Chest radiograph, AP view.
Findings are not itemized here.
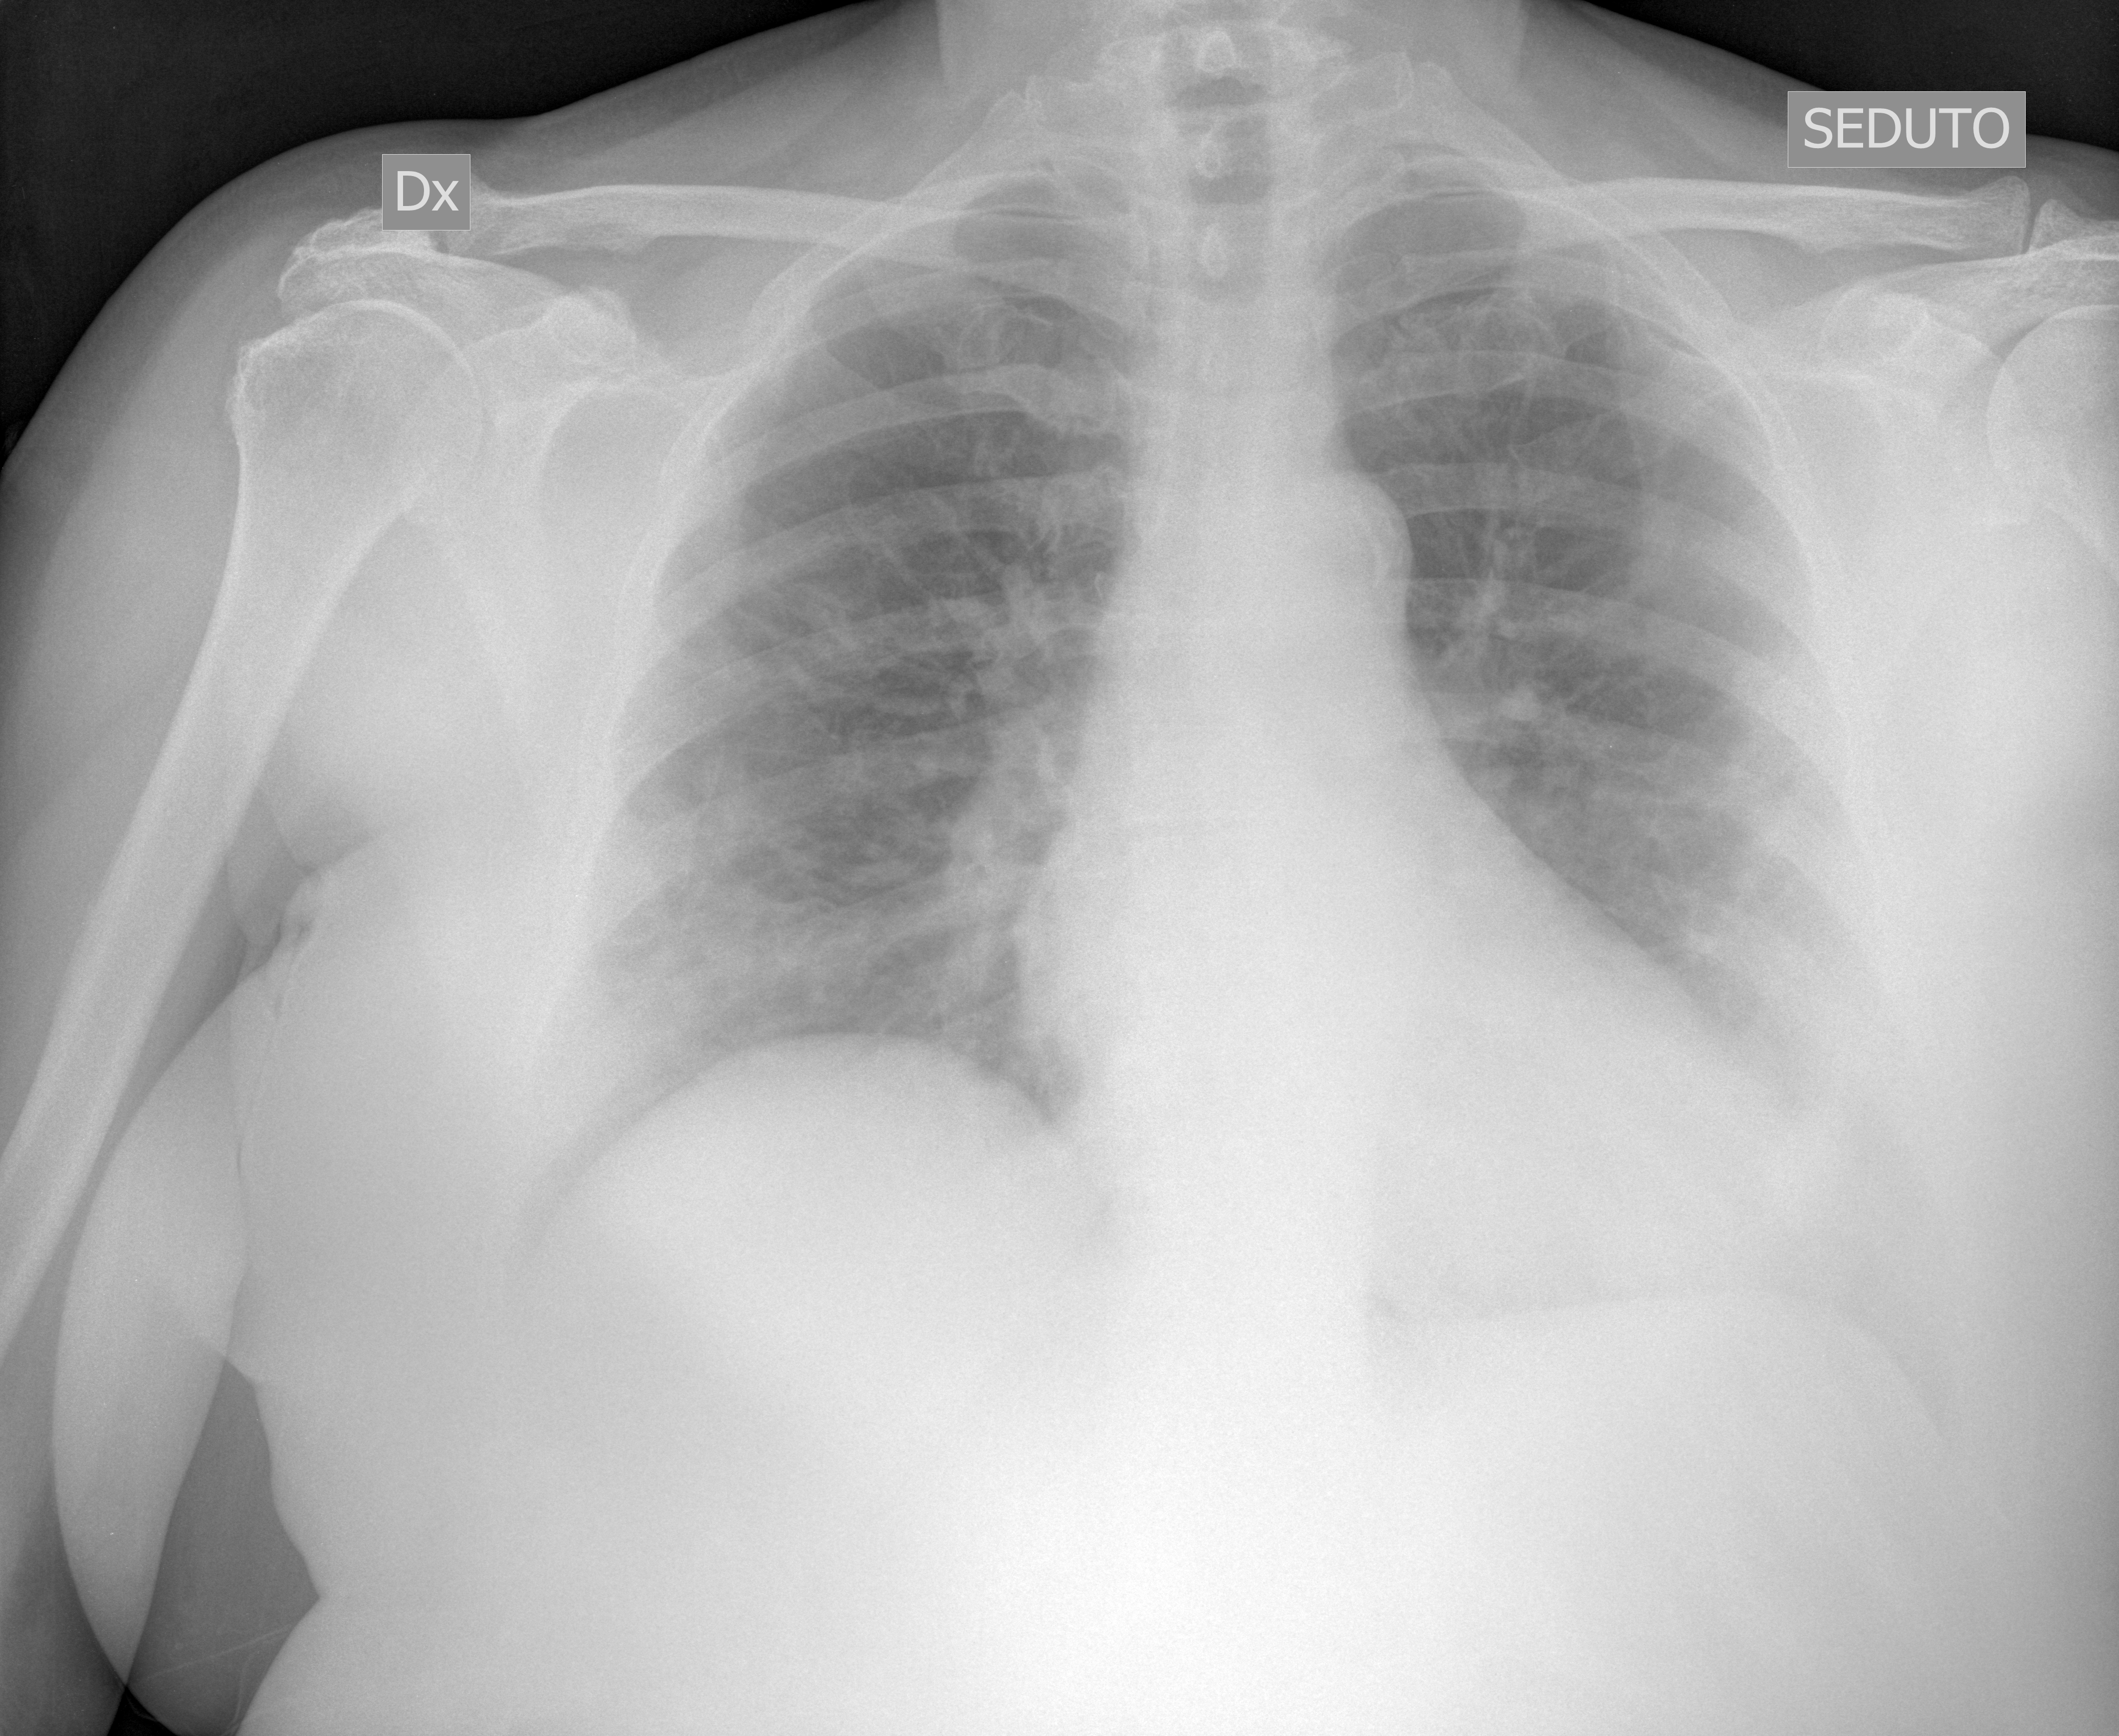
The nasopharyngeal swab was positive for SARS-CoV-2.